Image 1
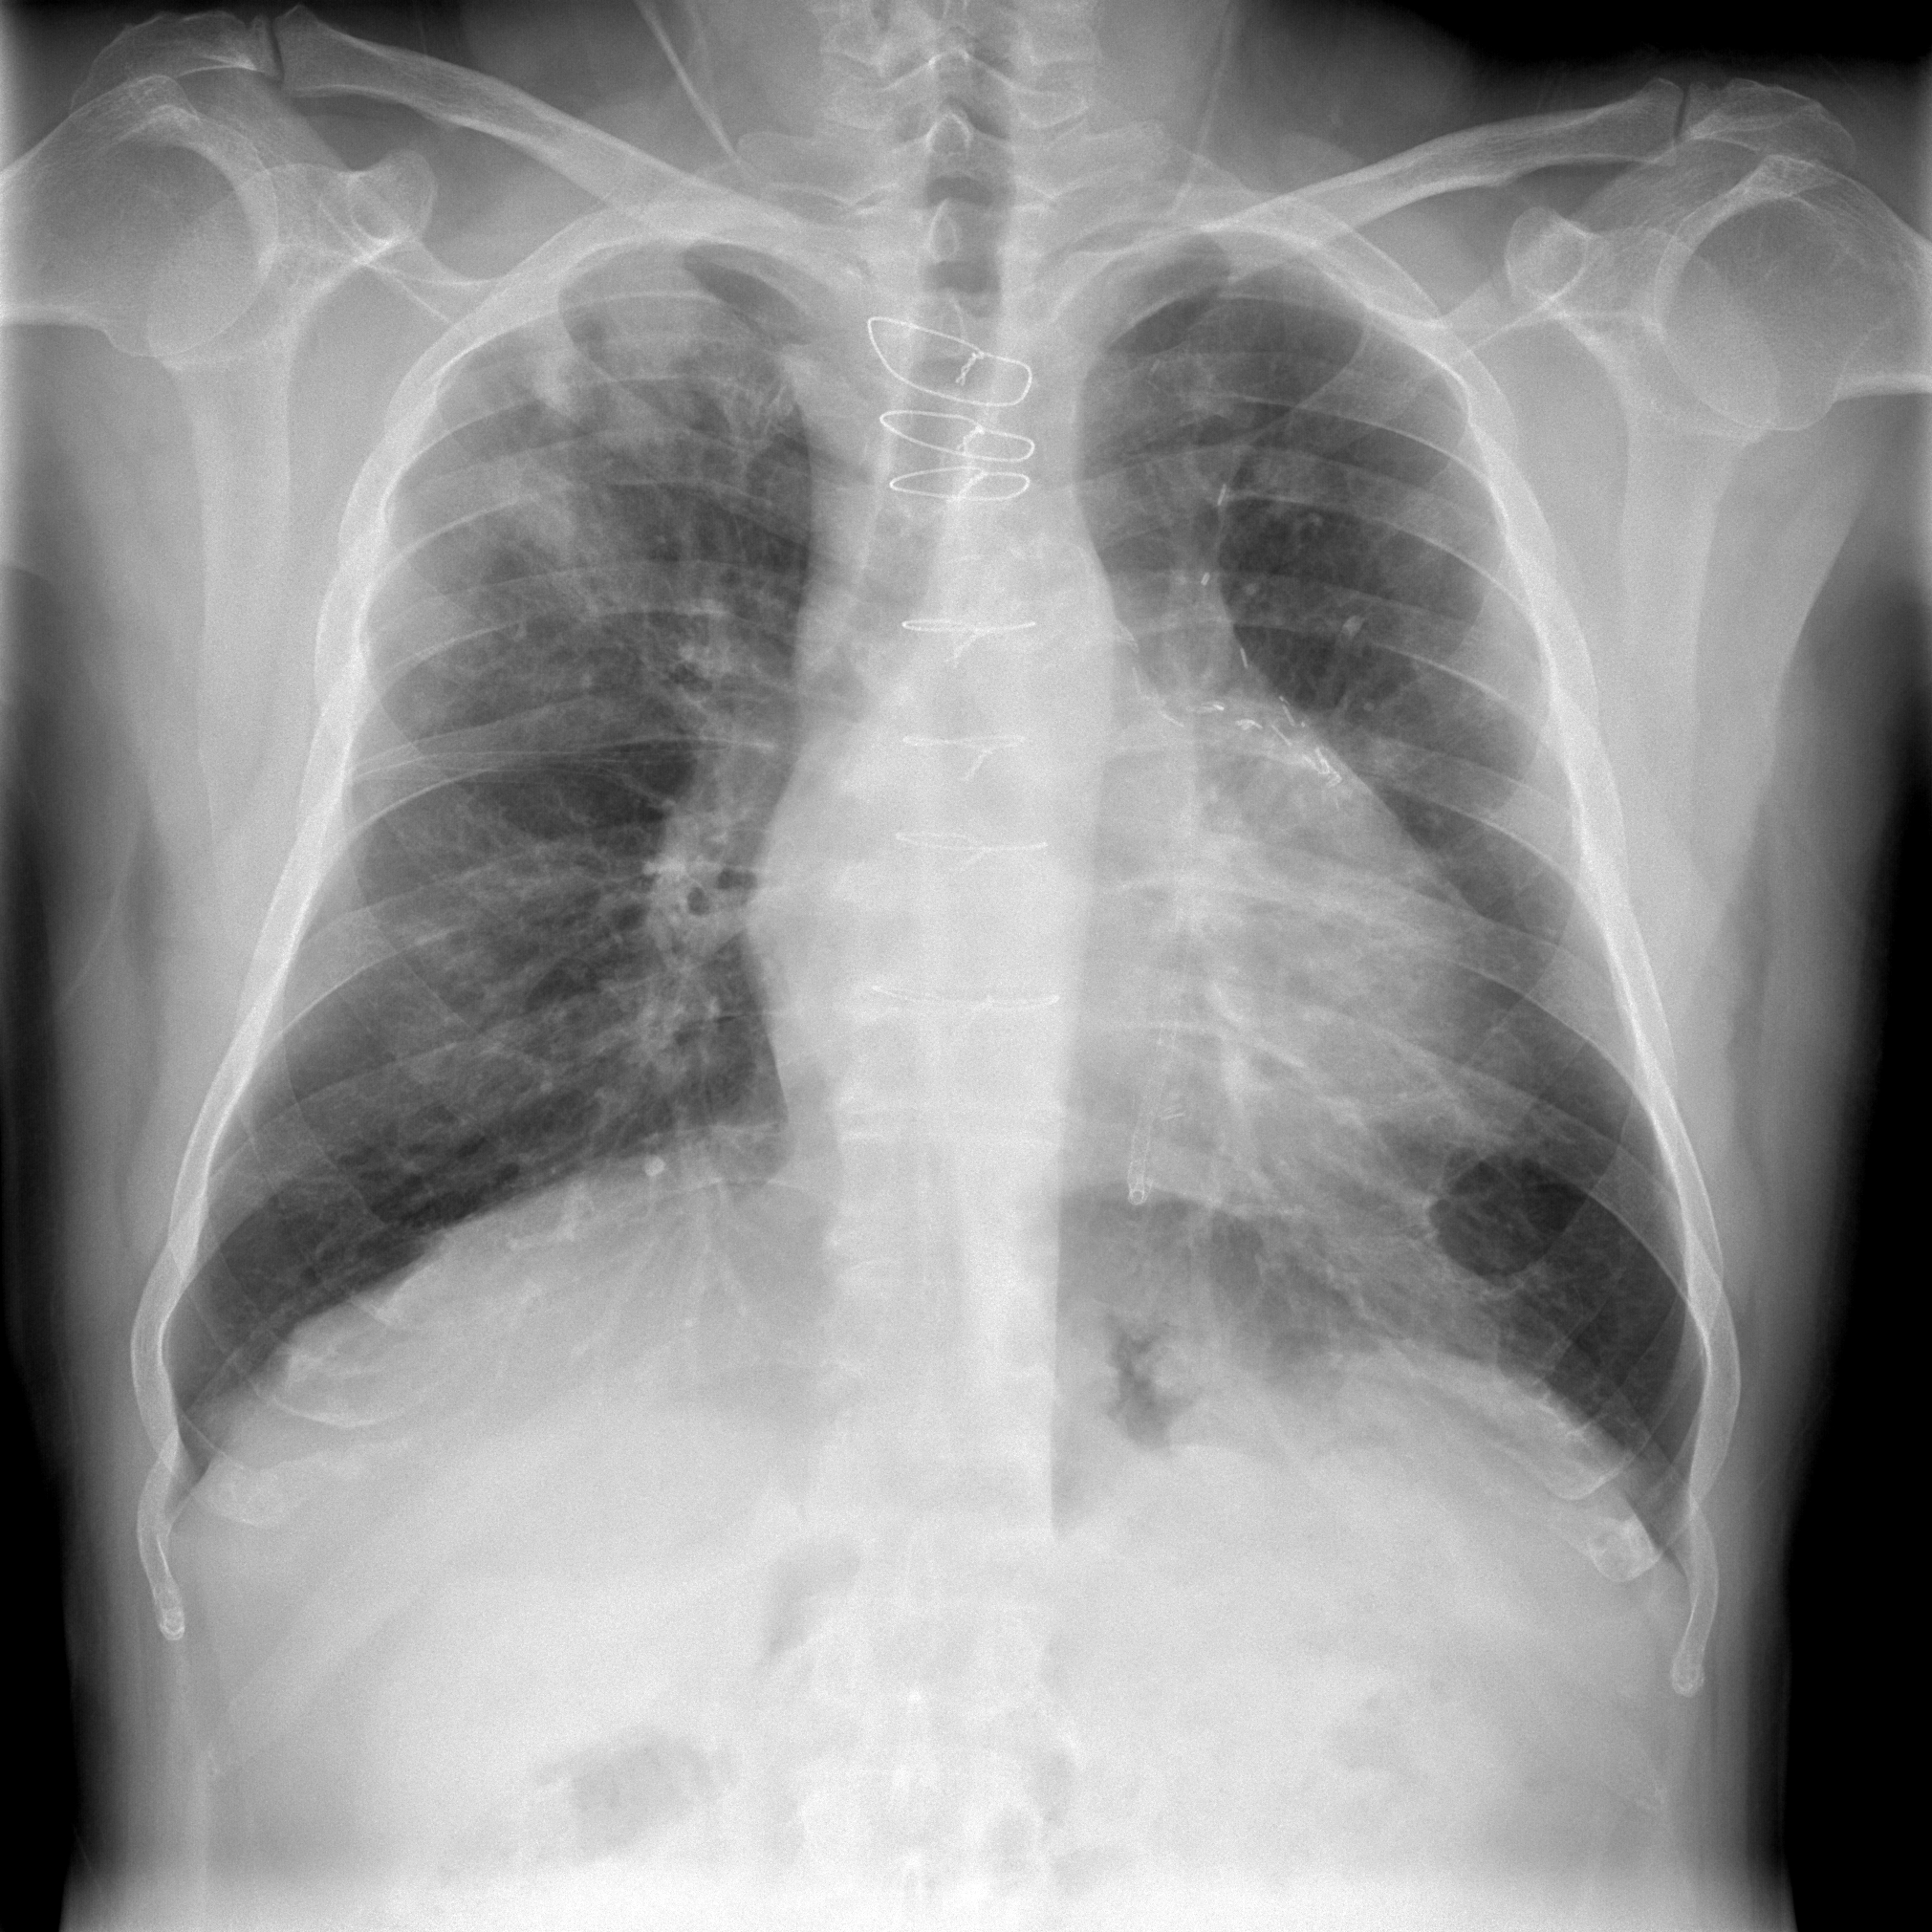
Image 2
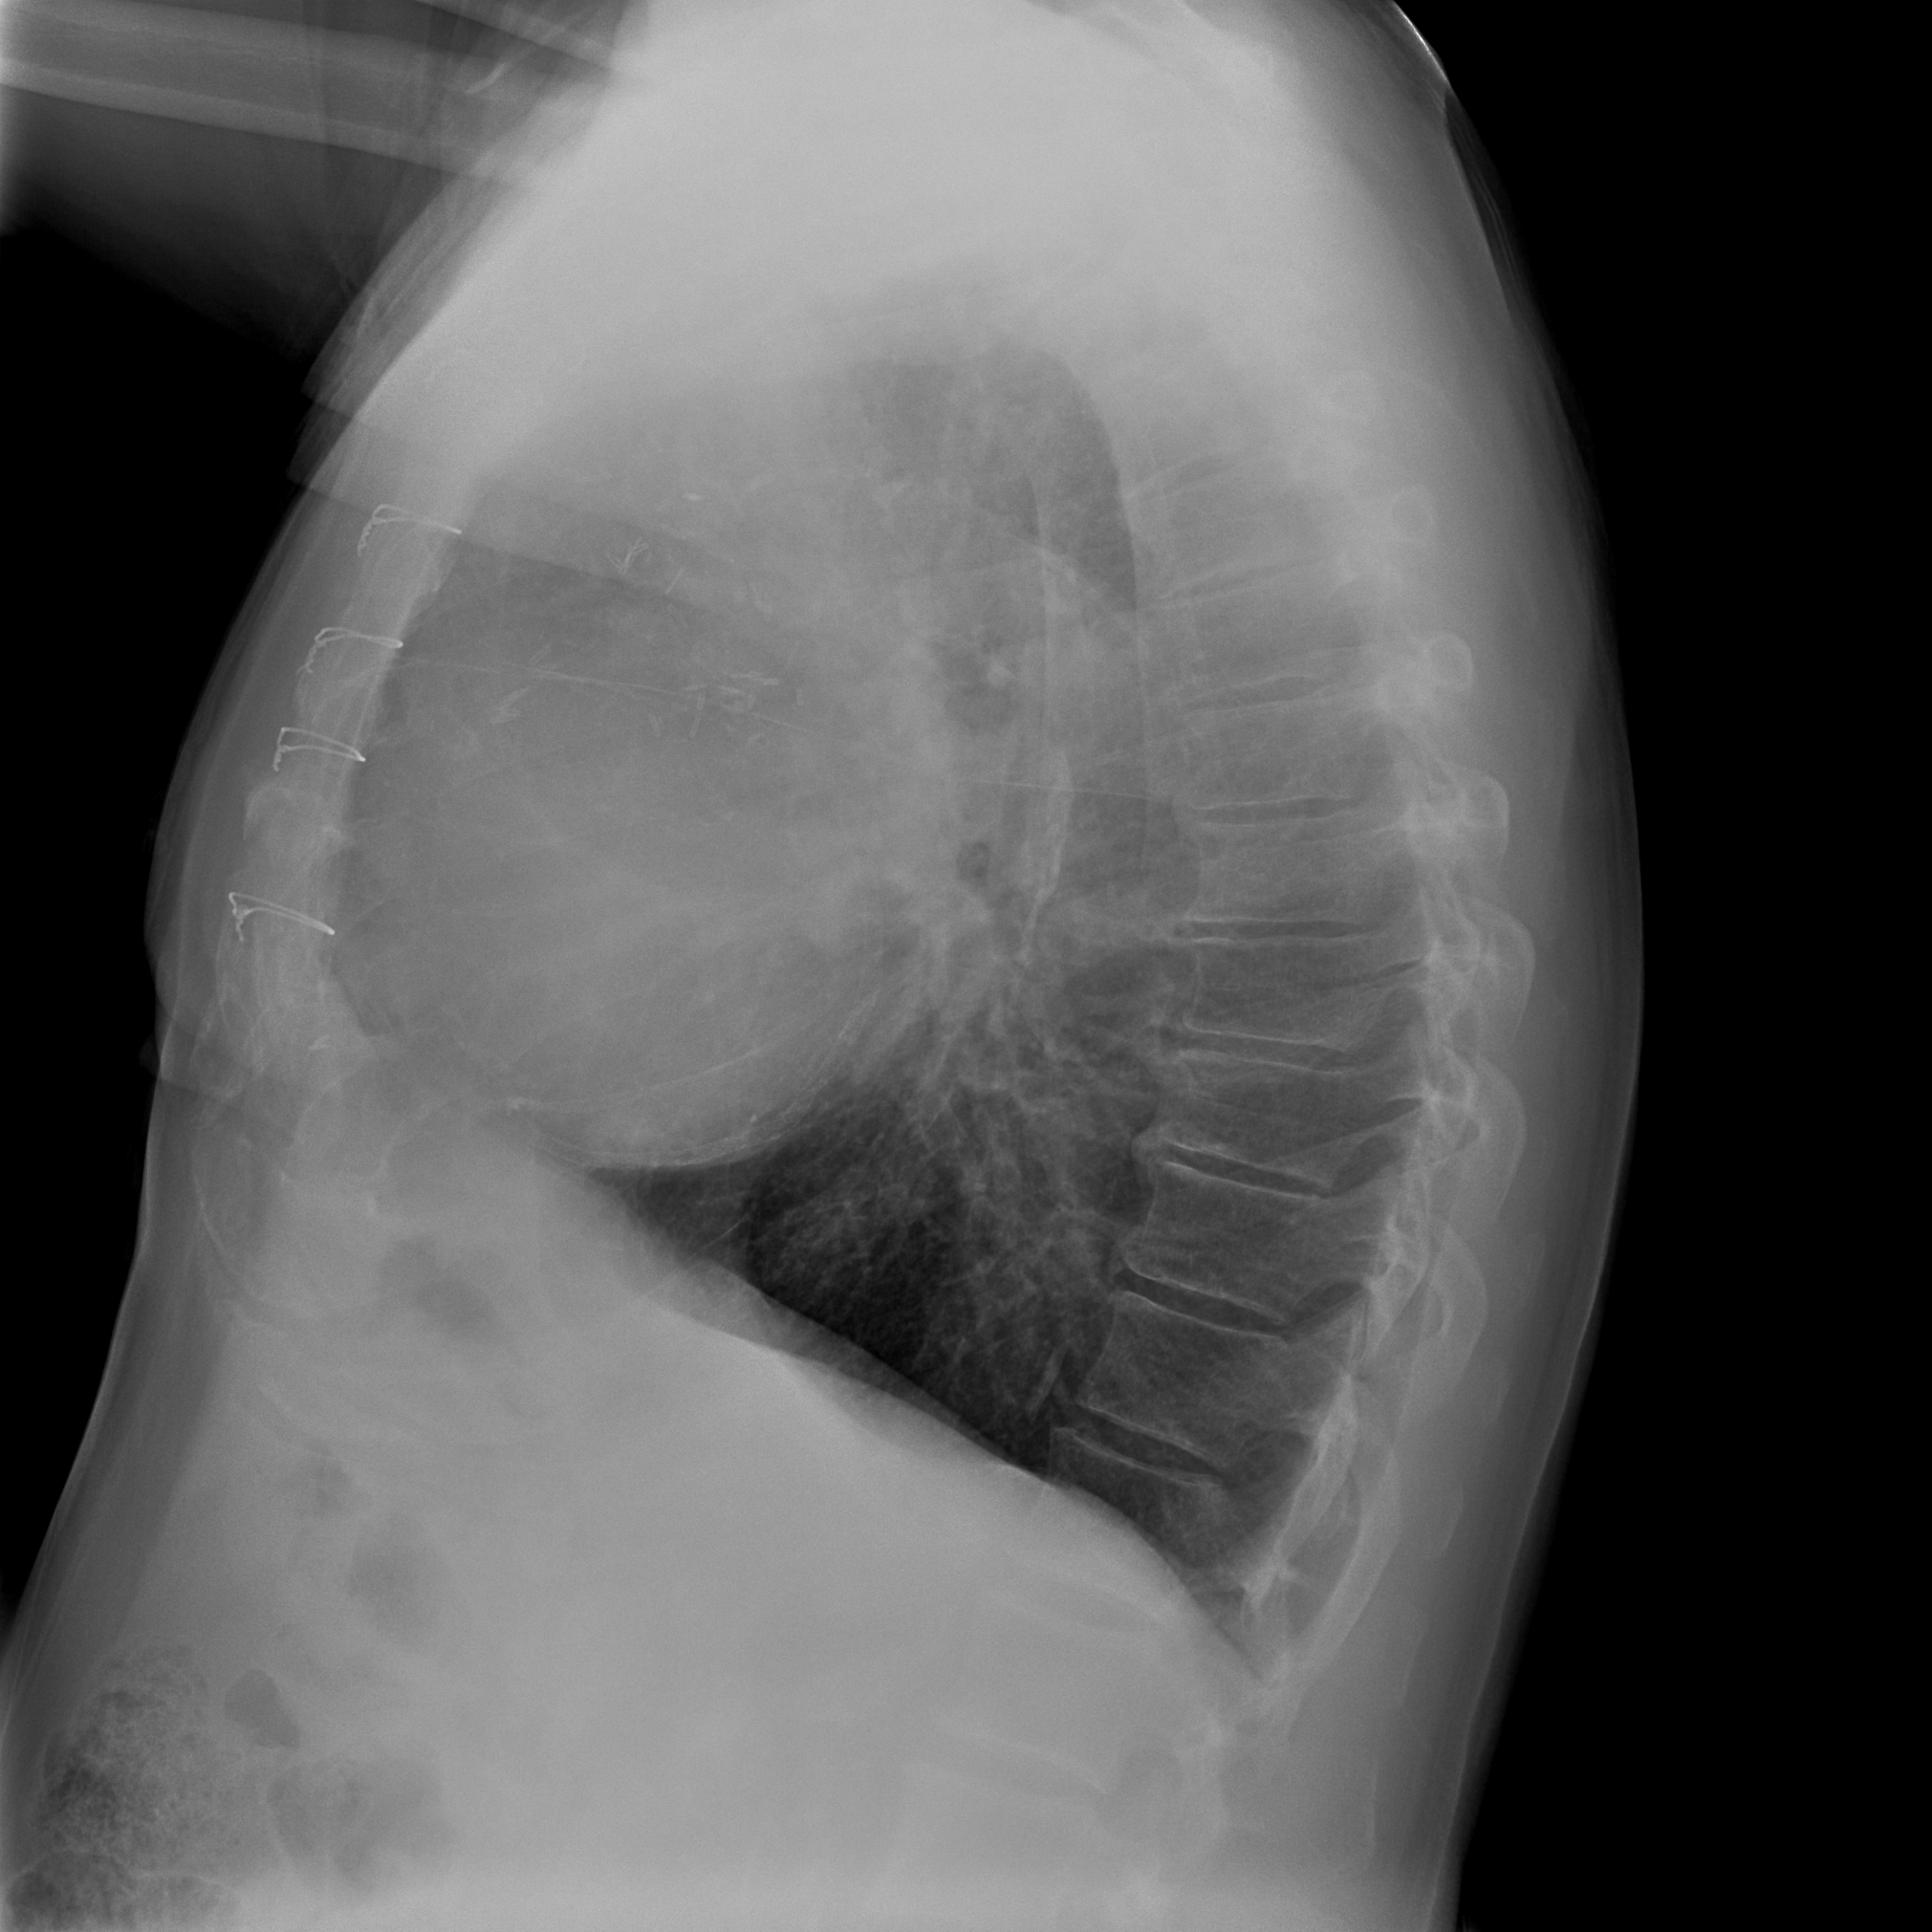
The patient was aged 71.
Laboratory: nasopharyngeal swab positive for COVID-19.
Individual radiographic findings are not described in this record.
{
  "study": "chest radiograph",
  "view": "PA (Image 1), lateral (Image 2)",
  "patient_sex": "male",
  "finding_label": "abnormal finding present"
}